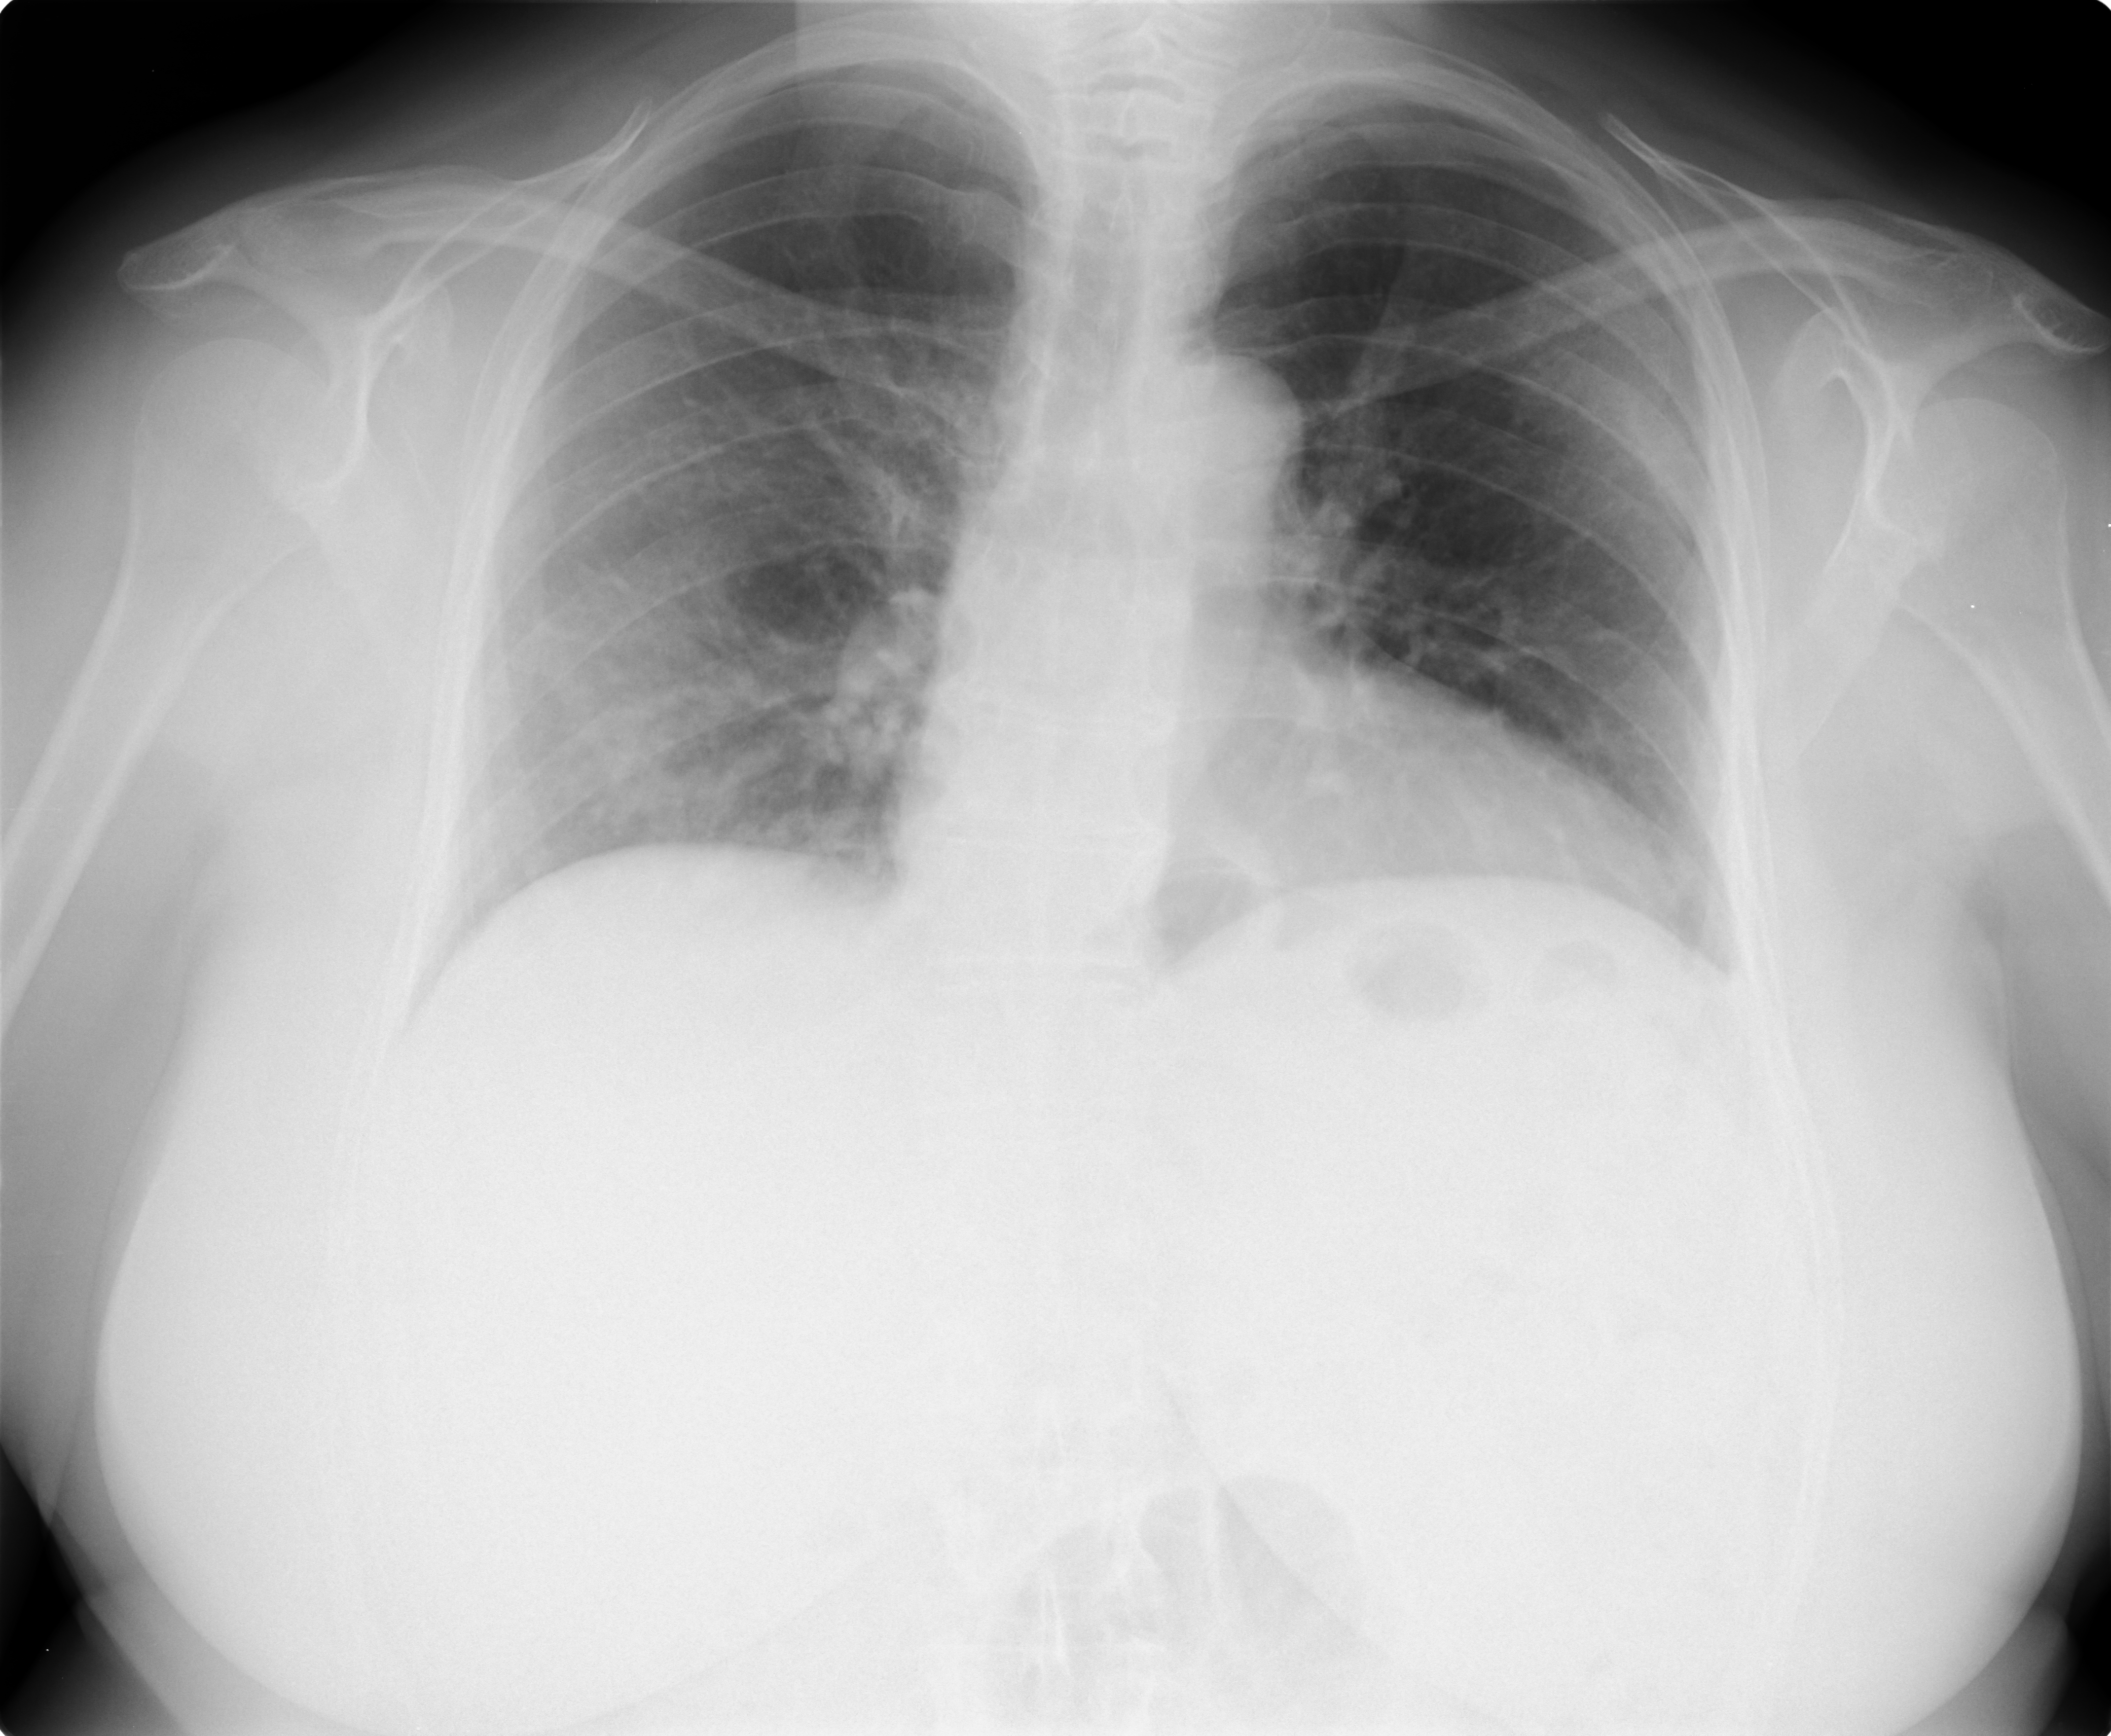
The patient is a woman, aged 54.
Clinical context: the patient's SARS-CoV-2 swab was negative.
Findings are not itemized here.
This is a radiograph of the chest.
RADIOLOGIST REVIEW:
Abnormal (finding recorded).